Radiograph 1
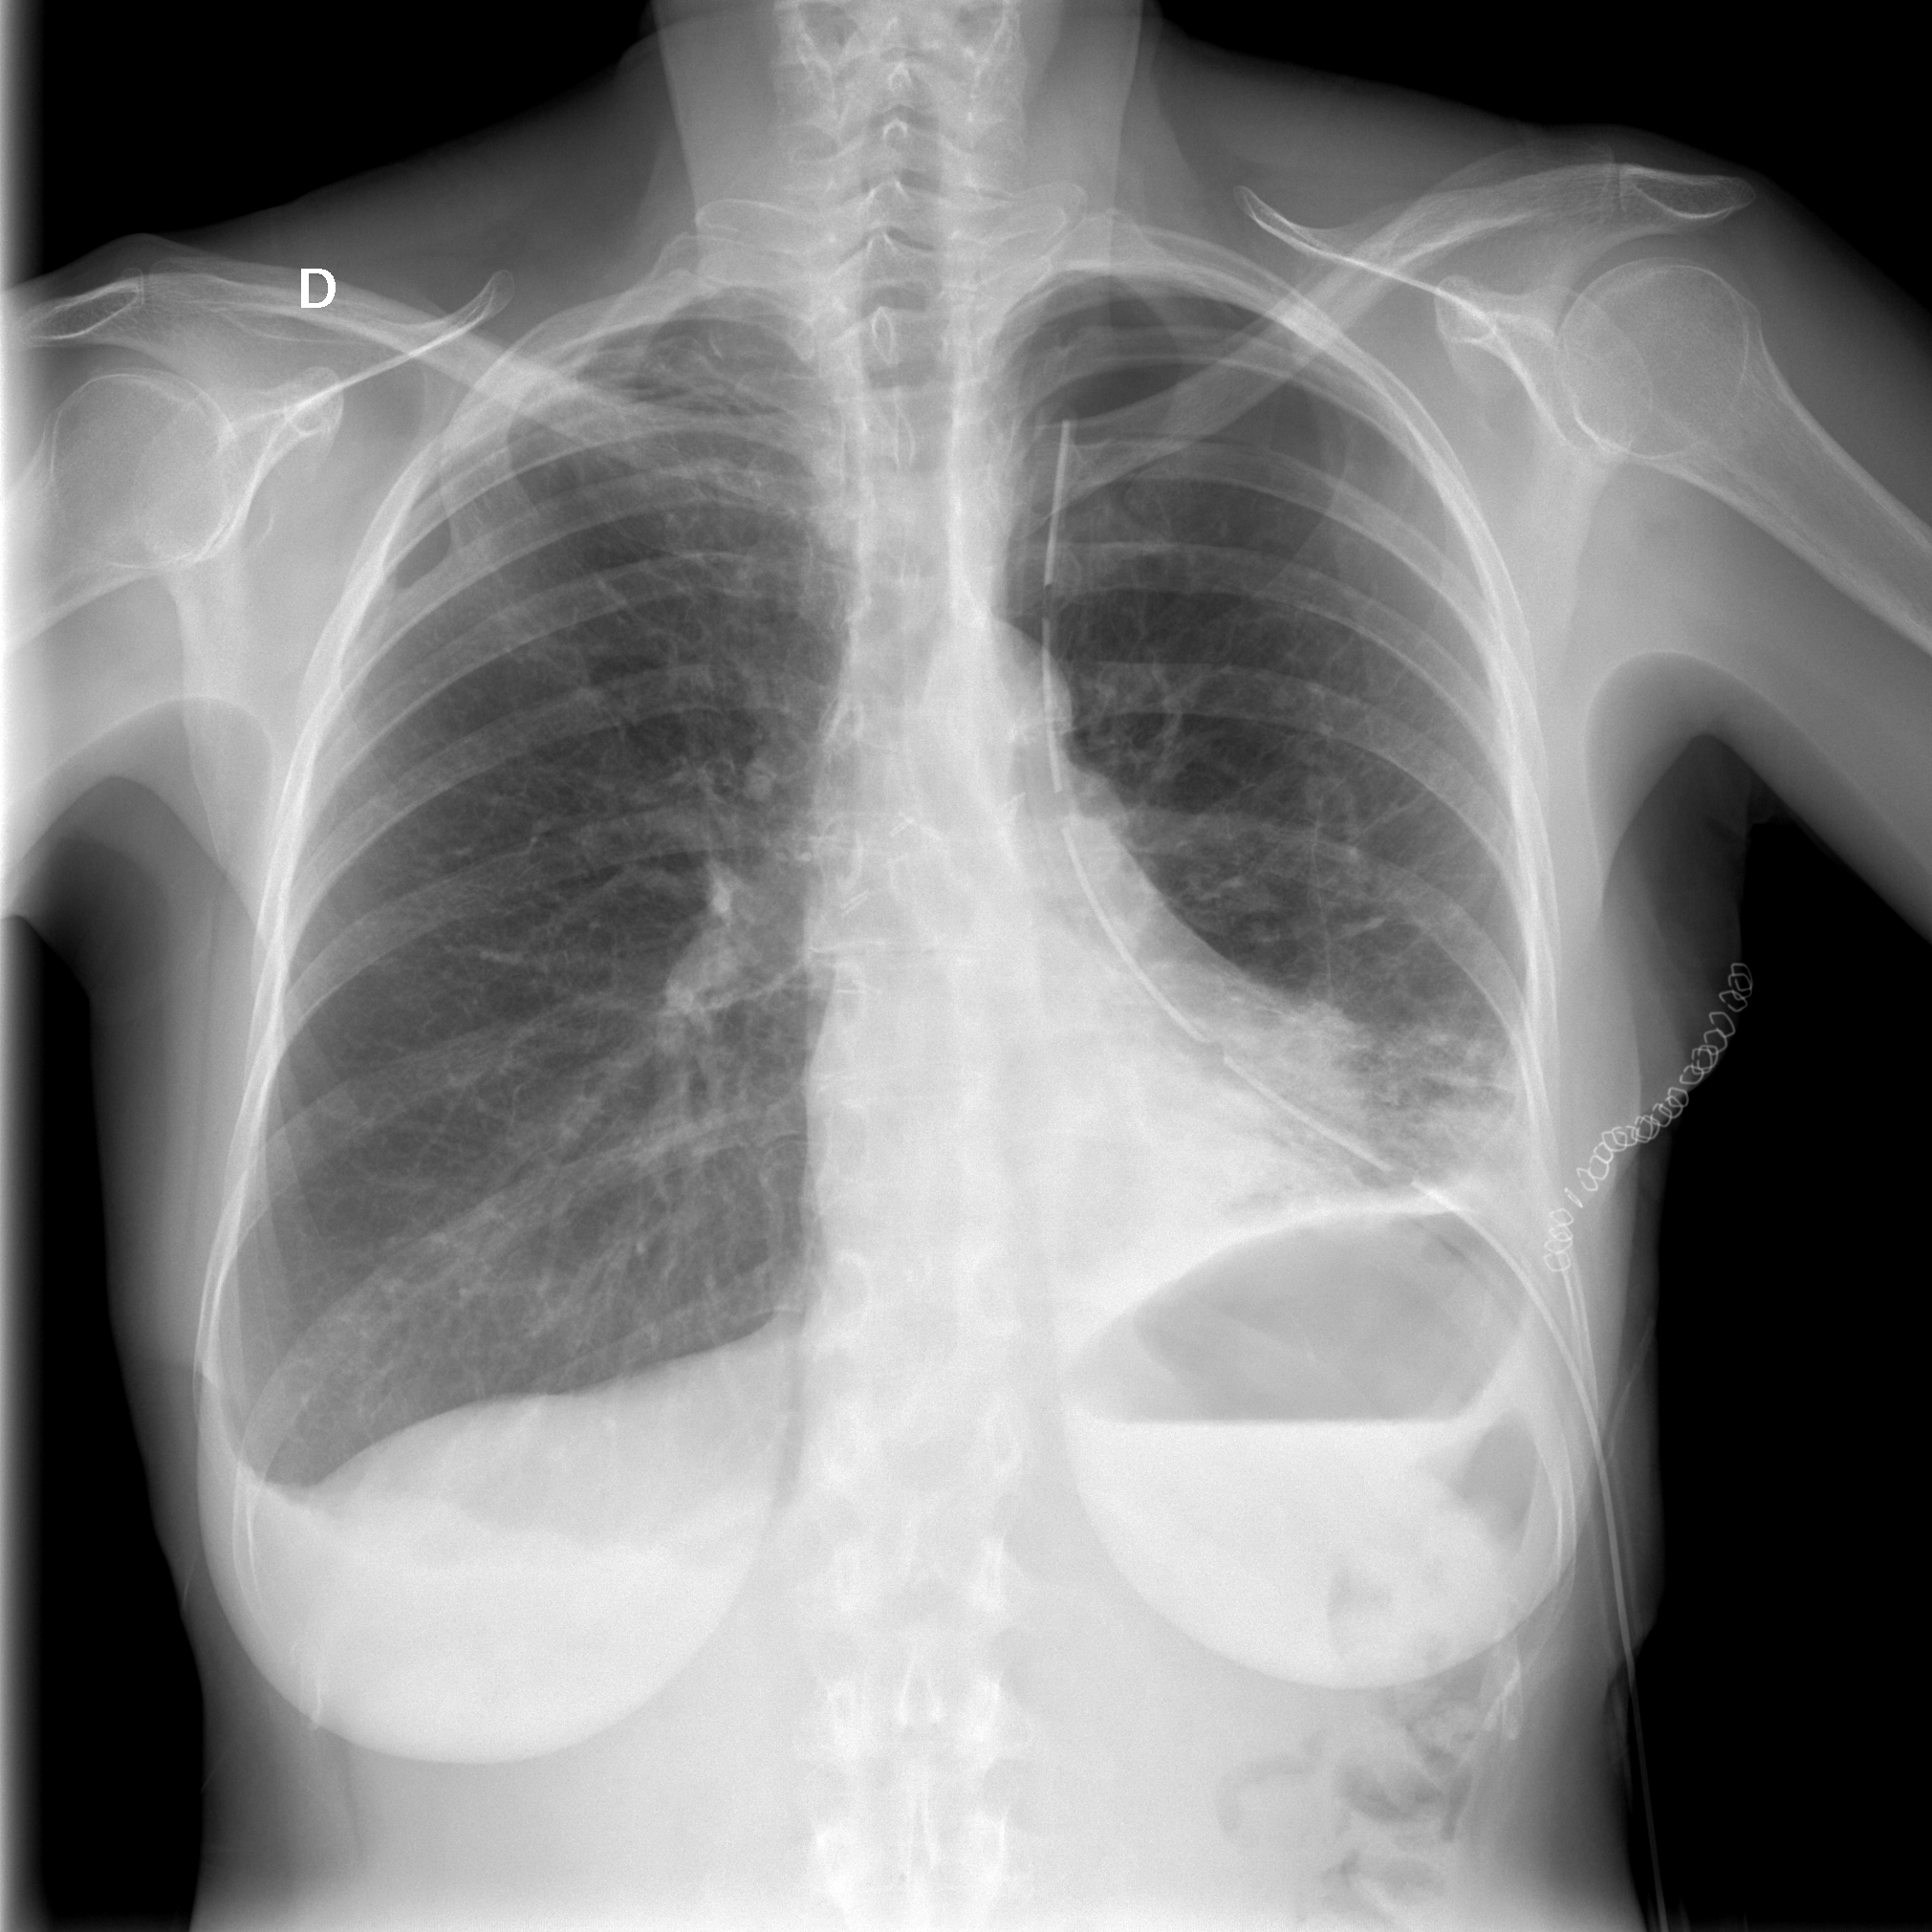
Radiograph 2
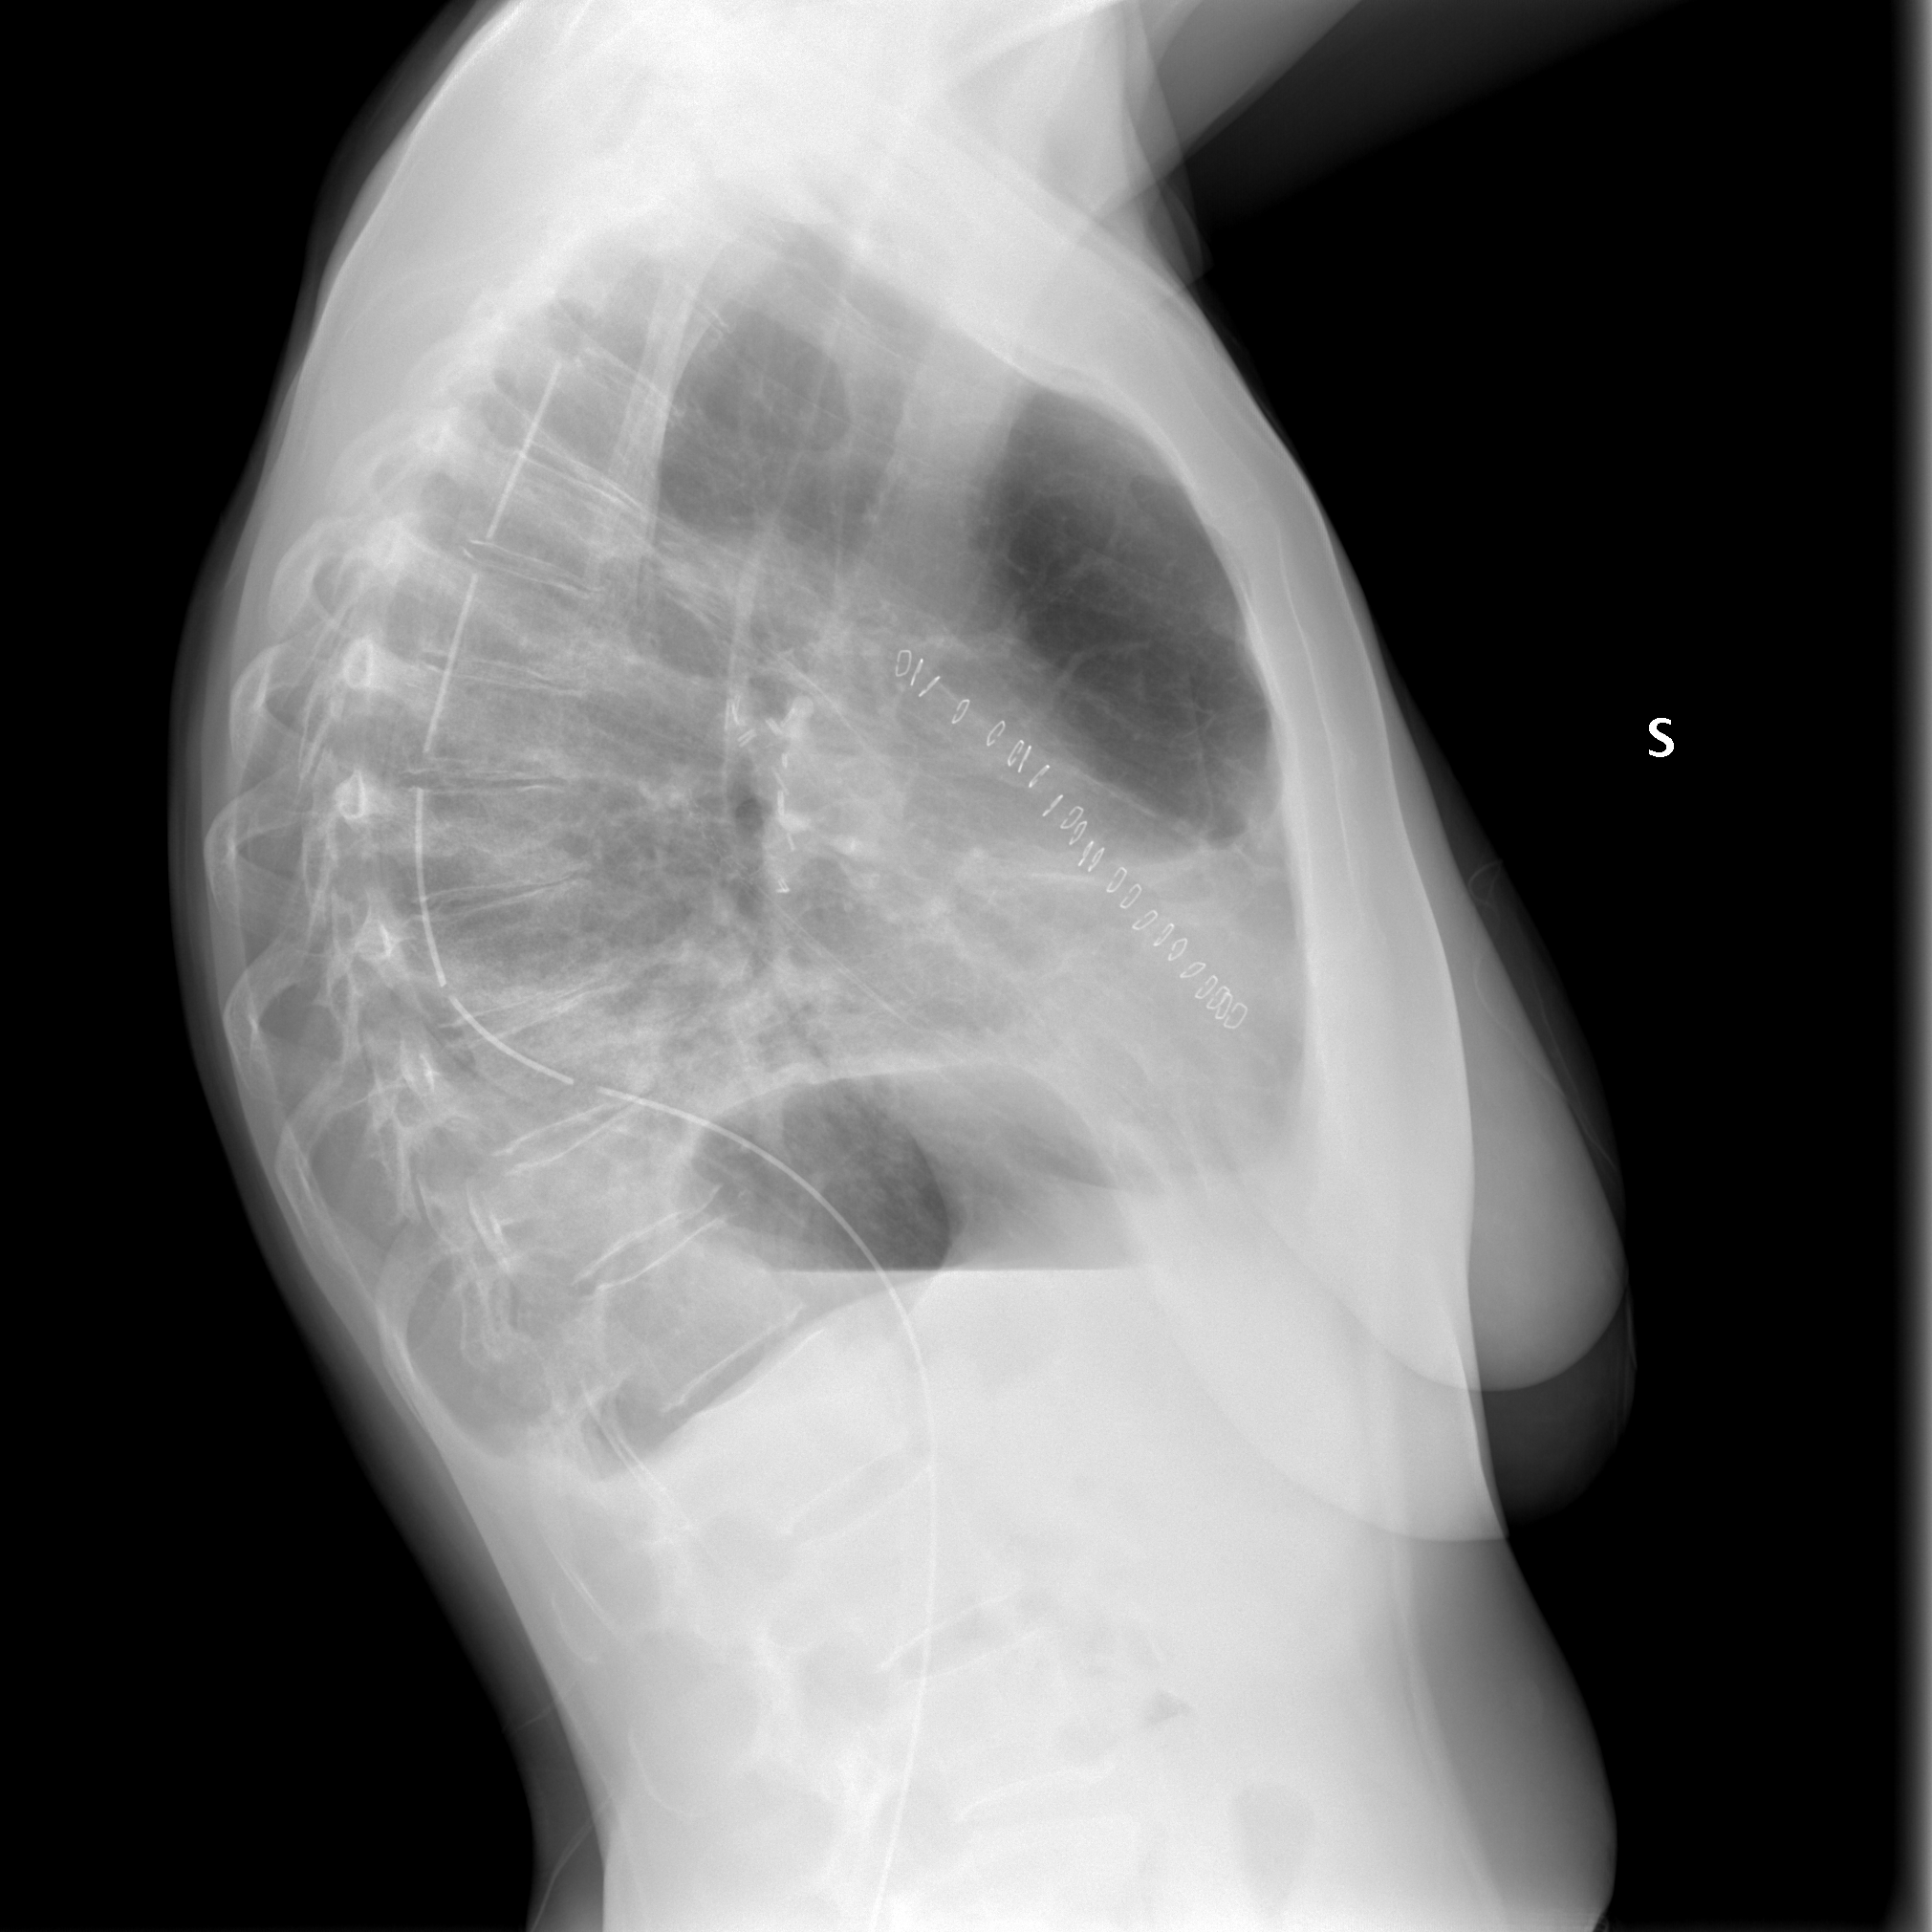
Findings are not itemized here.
Chest X-ray, two images: PA (Radiograph 1), lateral (Radiograph 2).
A nasopharyngeal swab did not detect SARS-CoV-2 in this patient.
An abnormal finding was recorded.